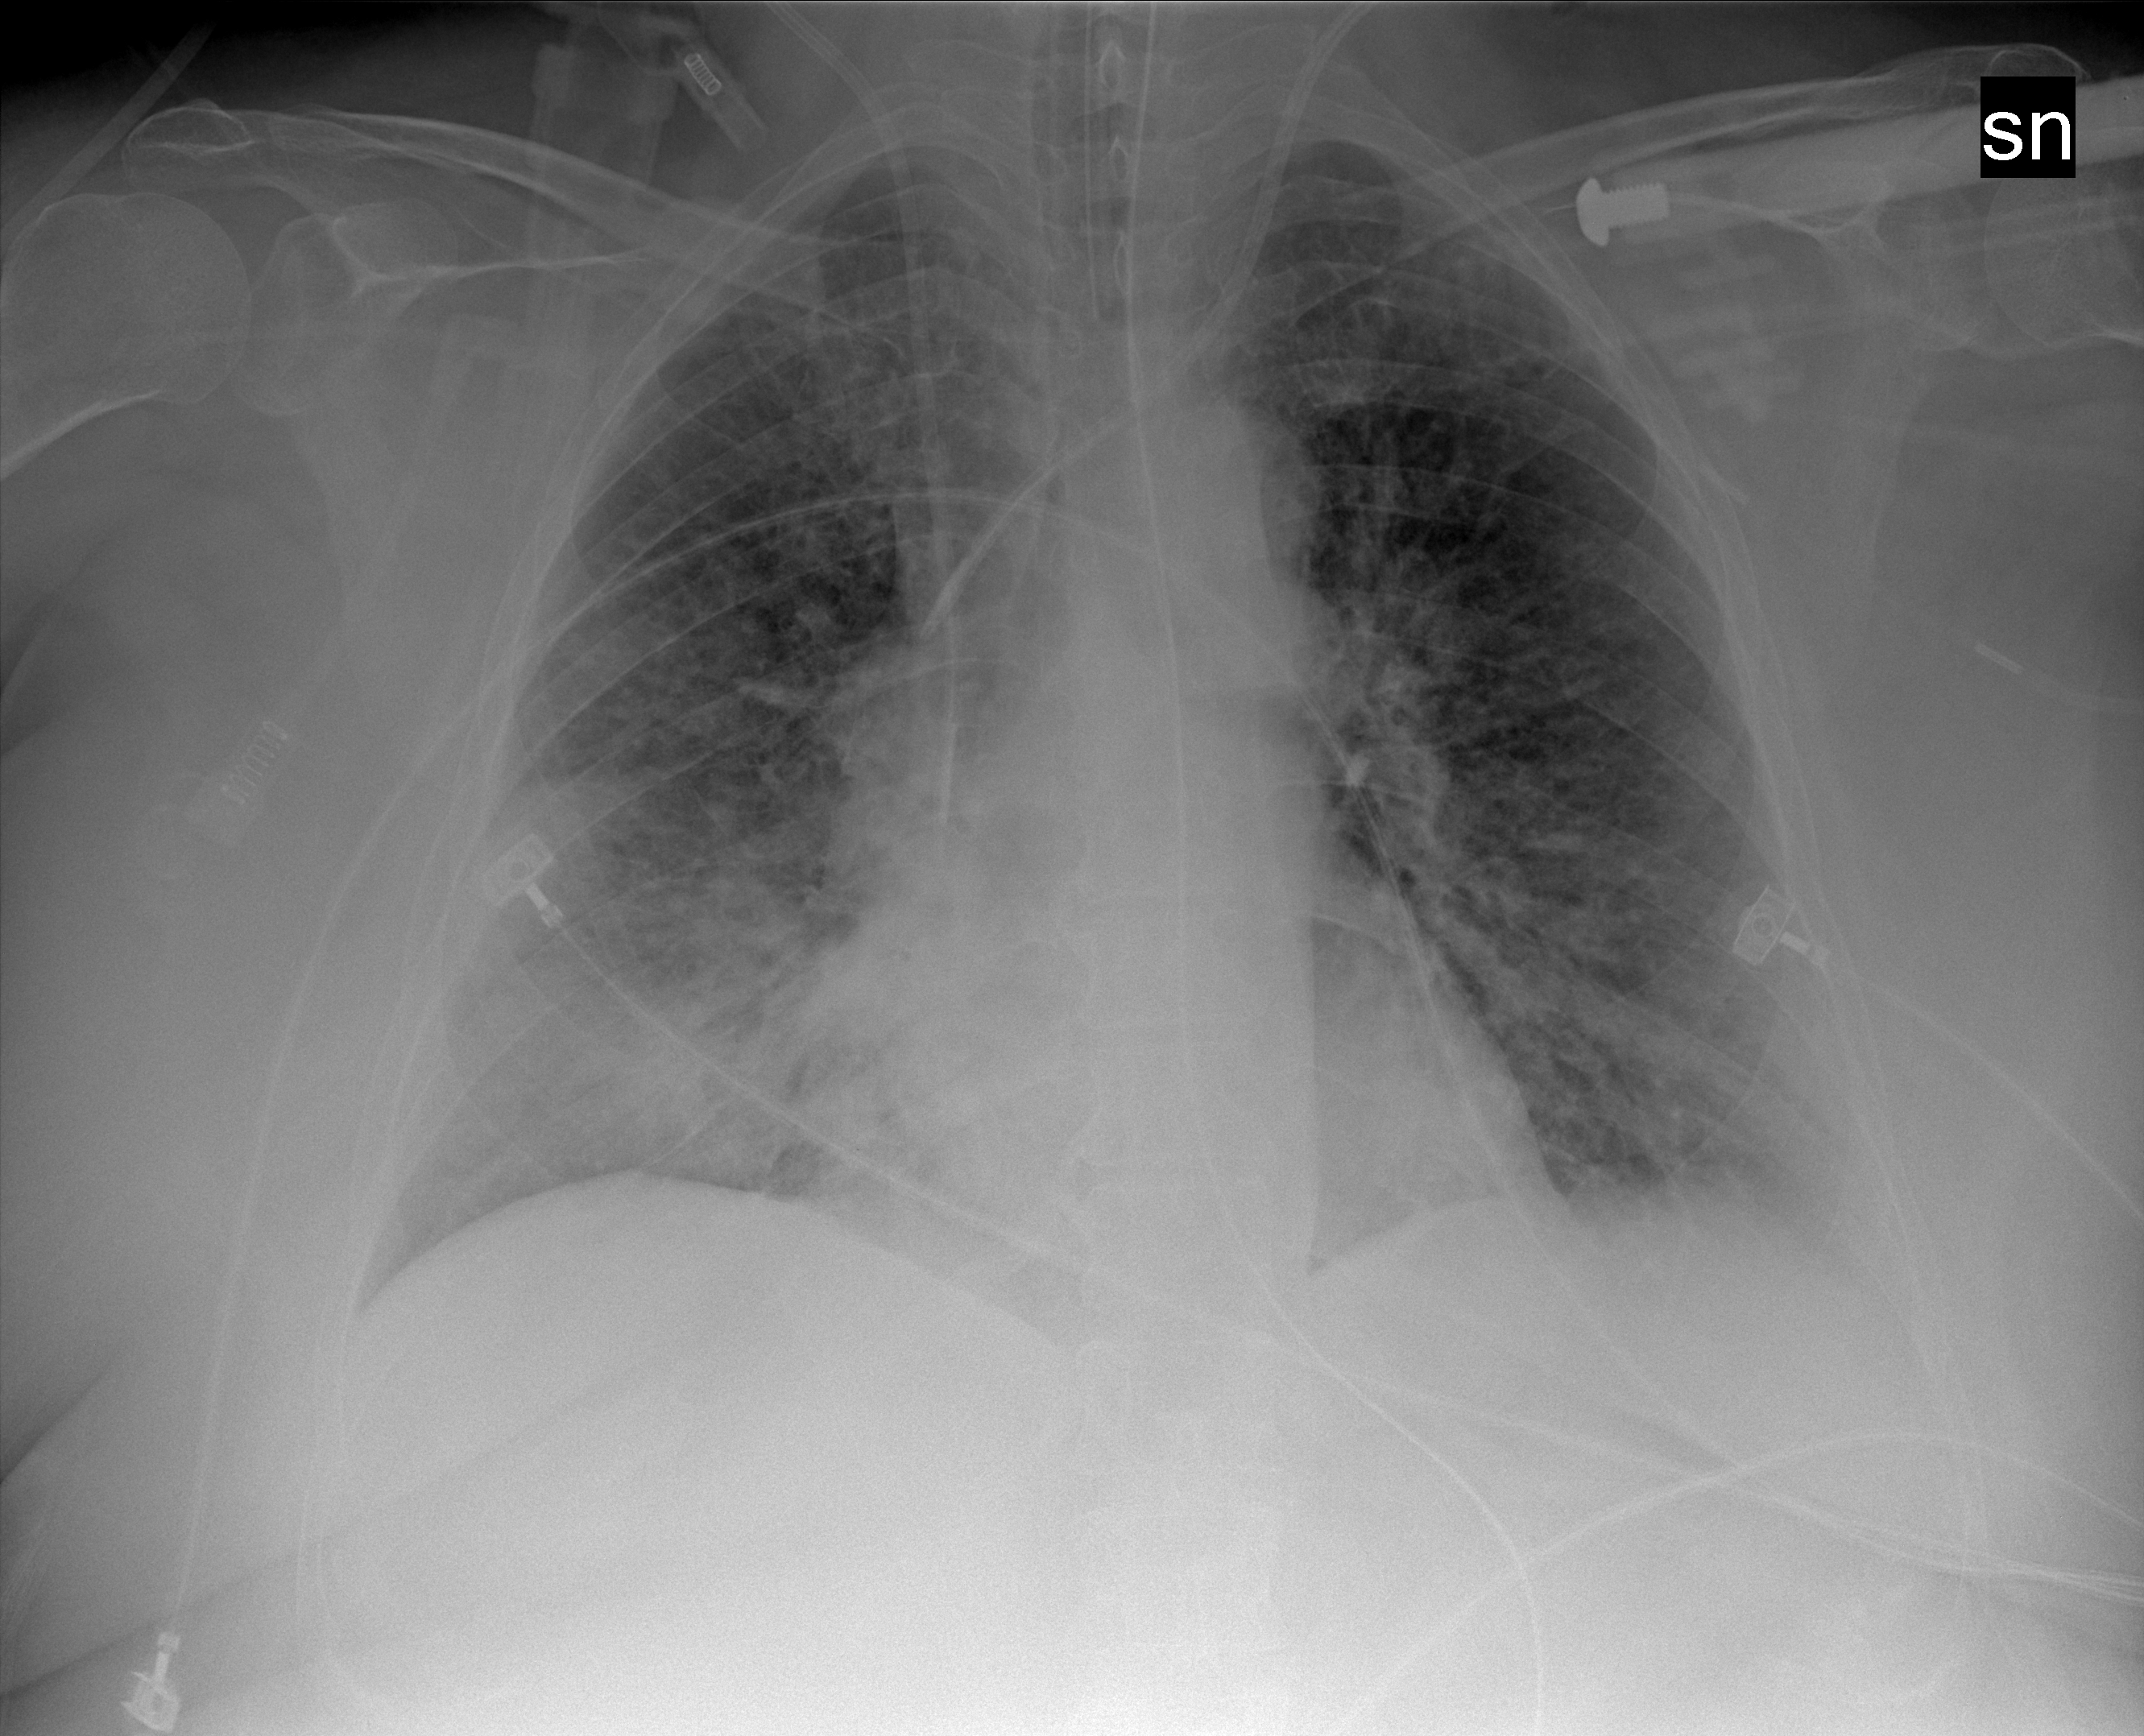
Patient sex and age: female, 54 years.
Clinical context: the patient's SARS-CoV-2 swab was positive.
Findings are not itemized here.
This is a chest radiograph in the AP projection.
Radiologists recorded an abnormal finding.